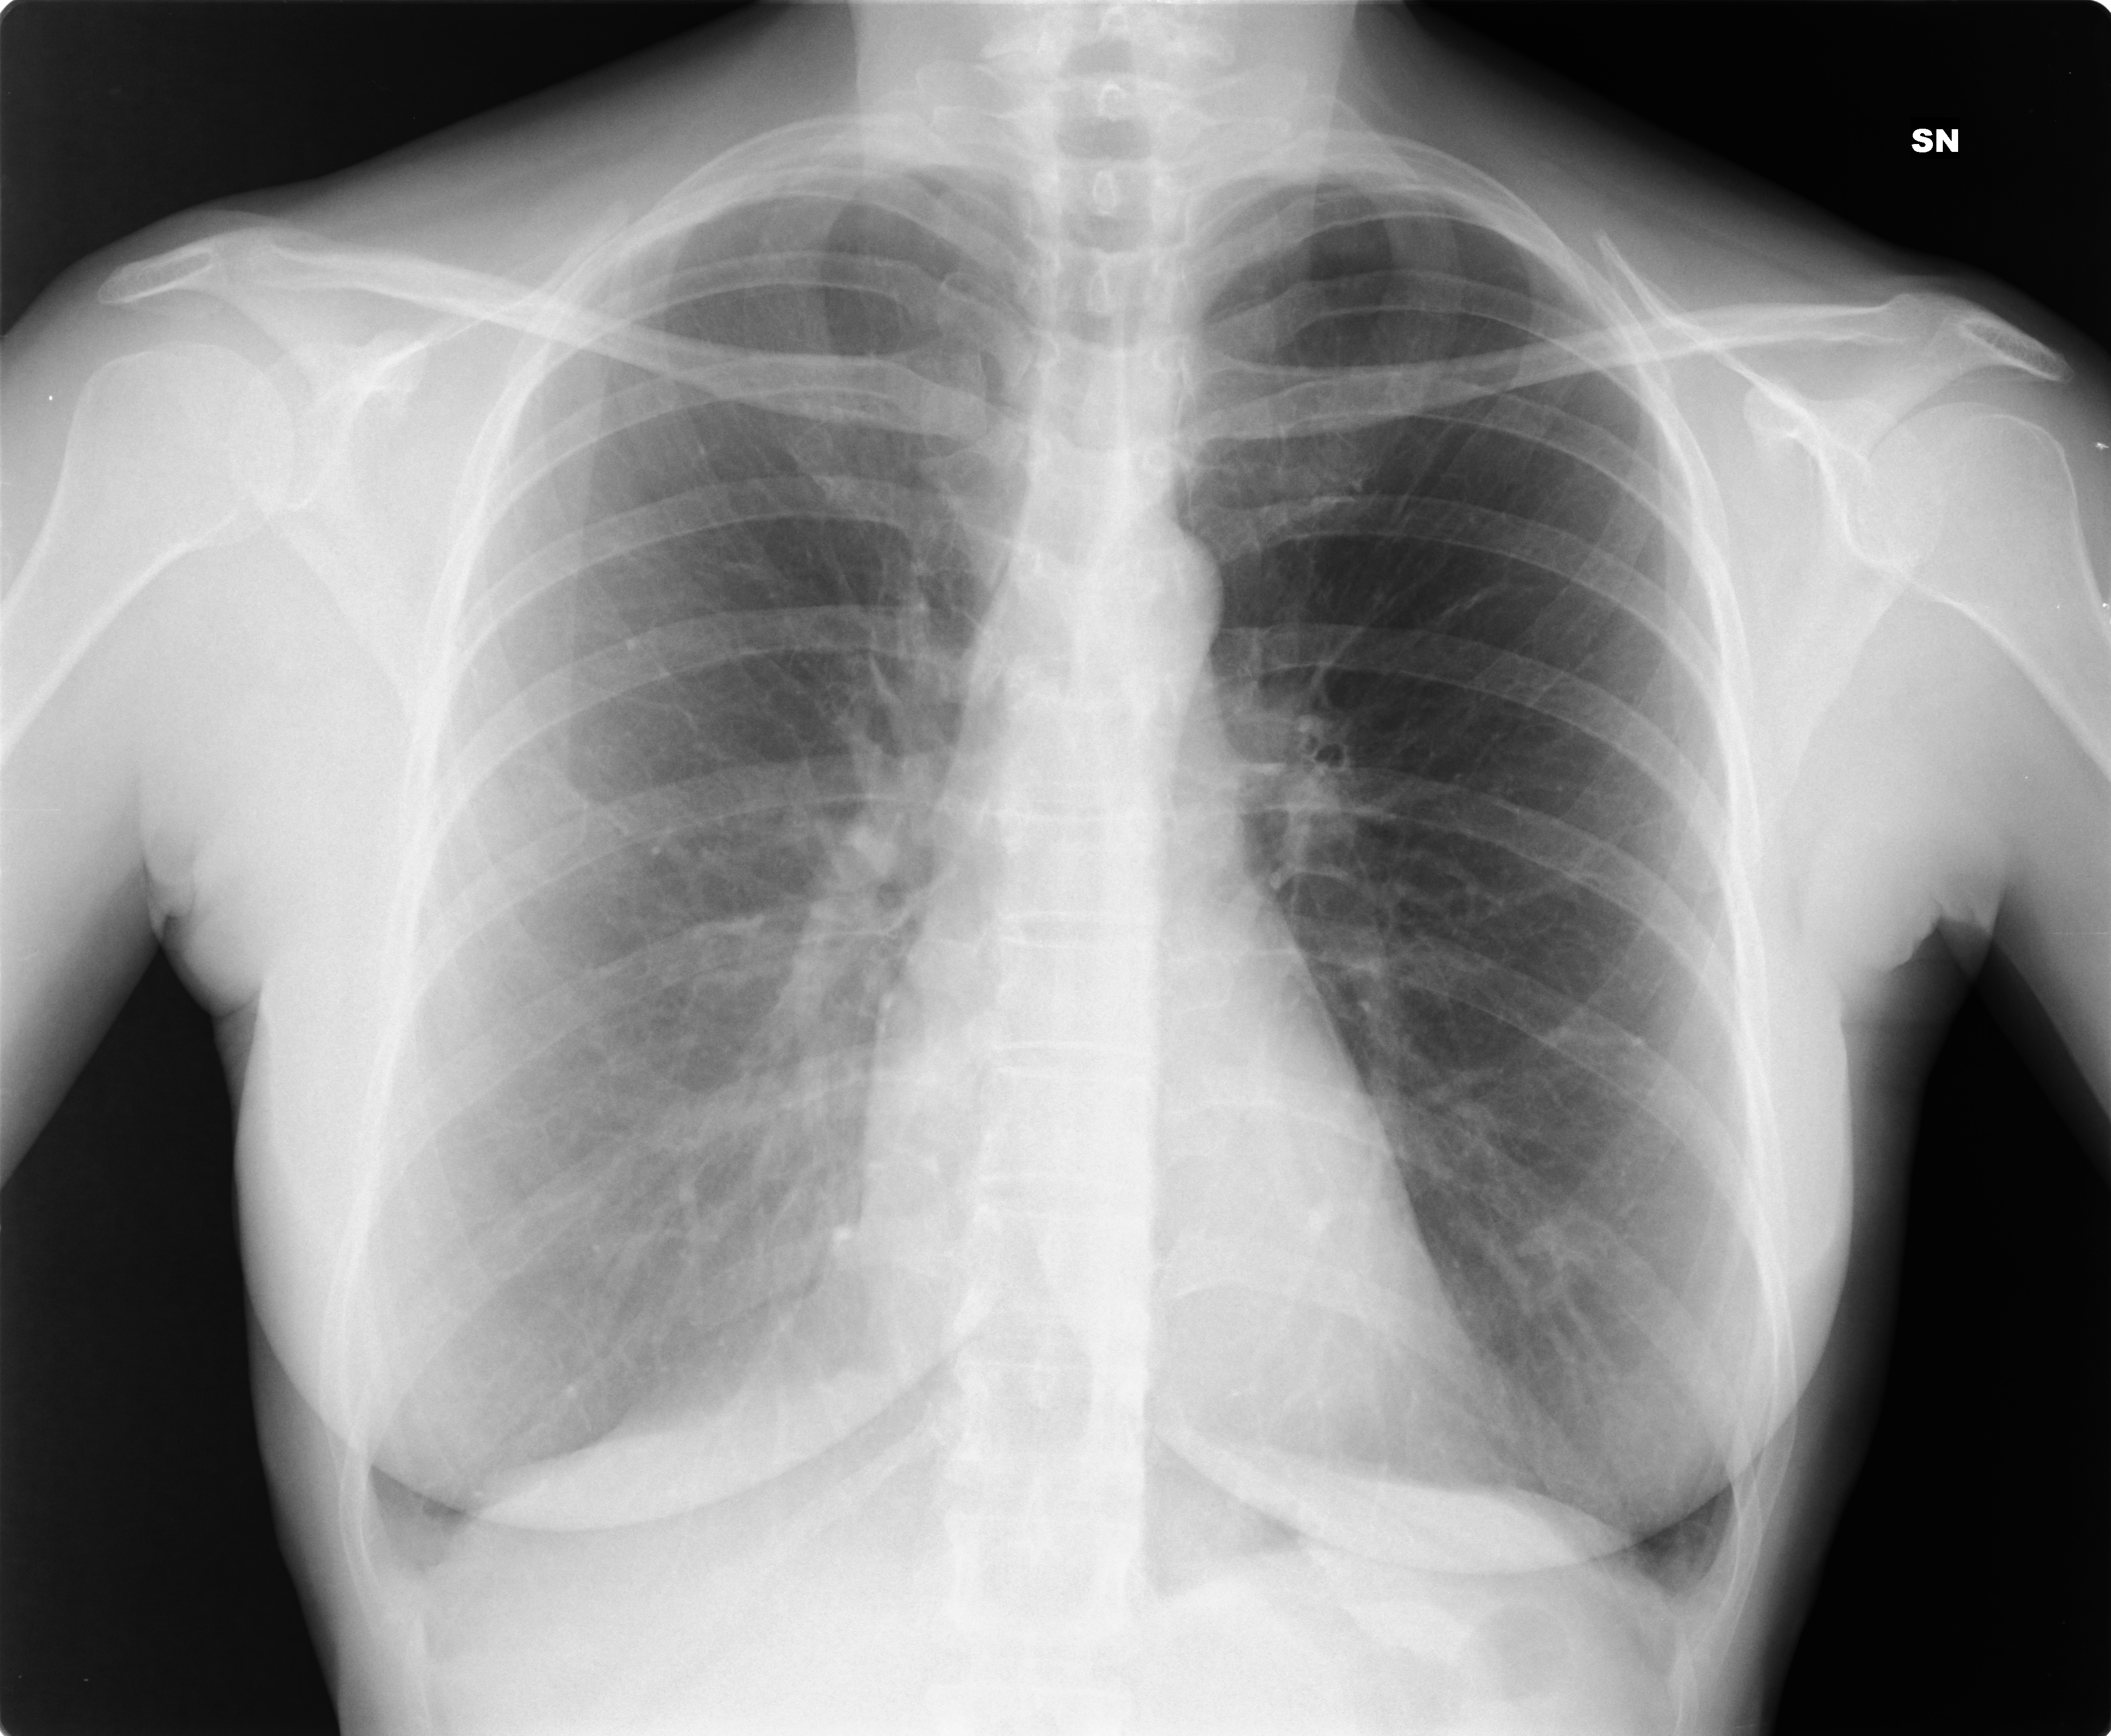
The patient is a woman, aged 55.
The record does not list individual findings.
Chest radiograph.
SARS-CoV-2 swab:
Positive (virus detected).
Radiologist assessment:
No apparent lung finding recorded.